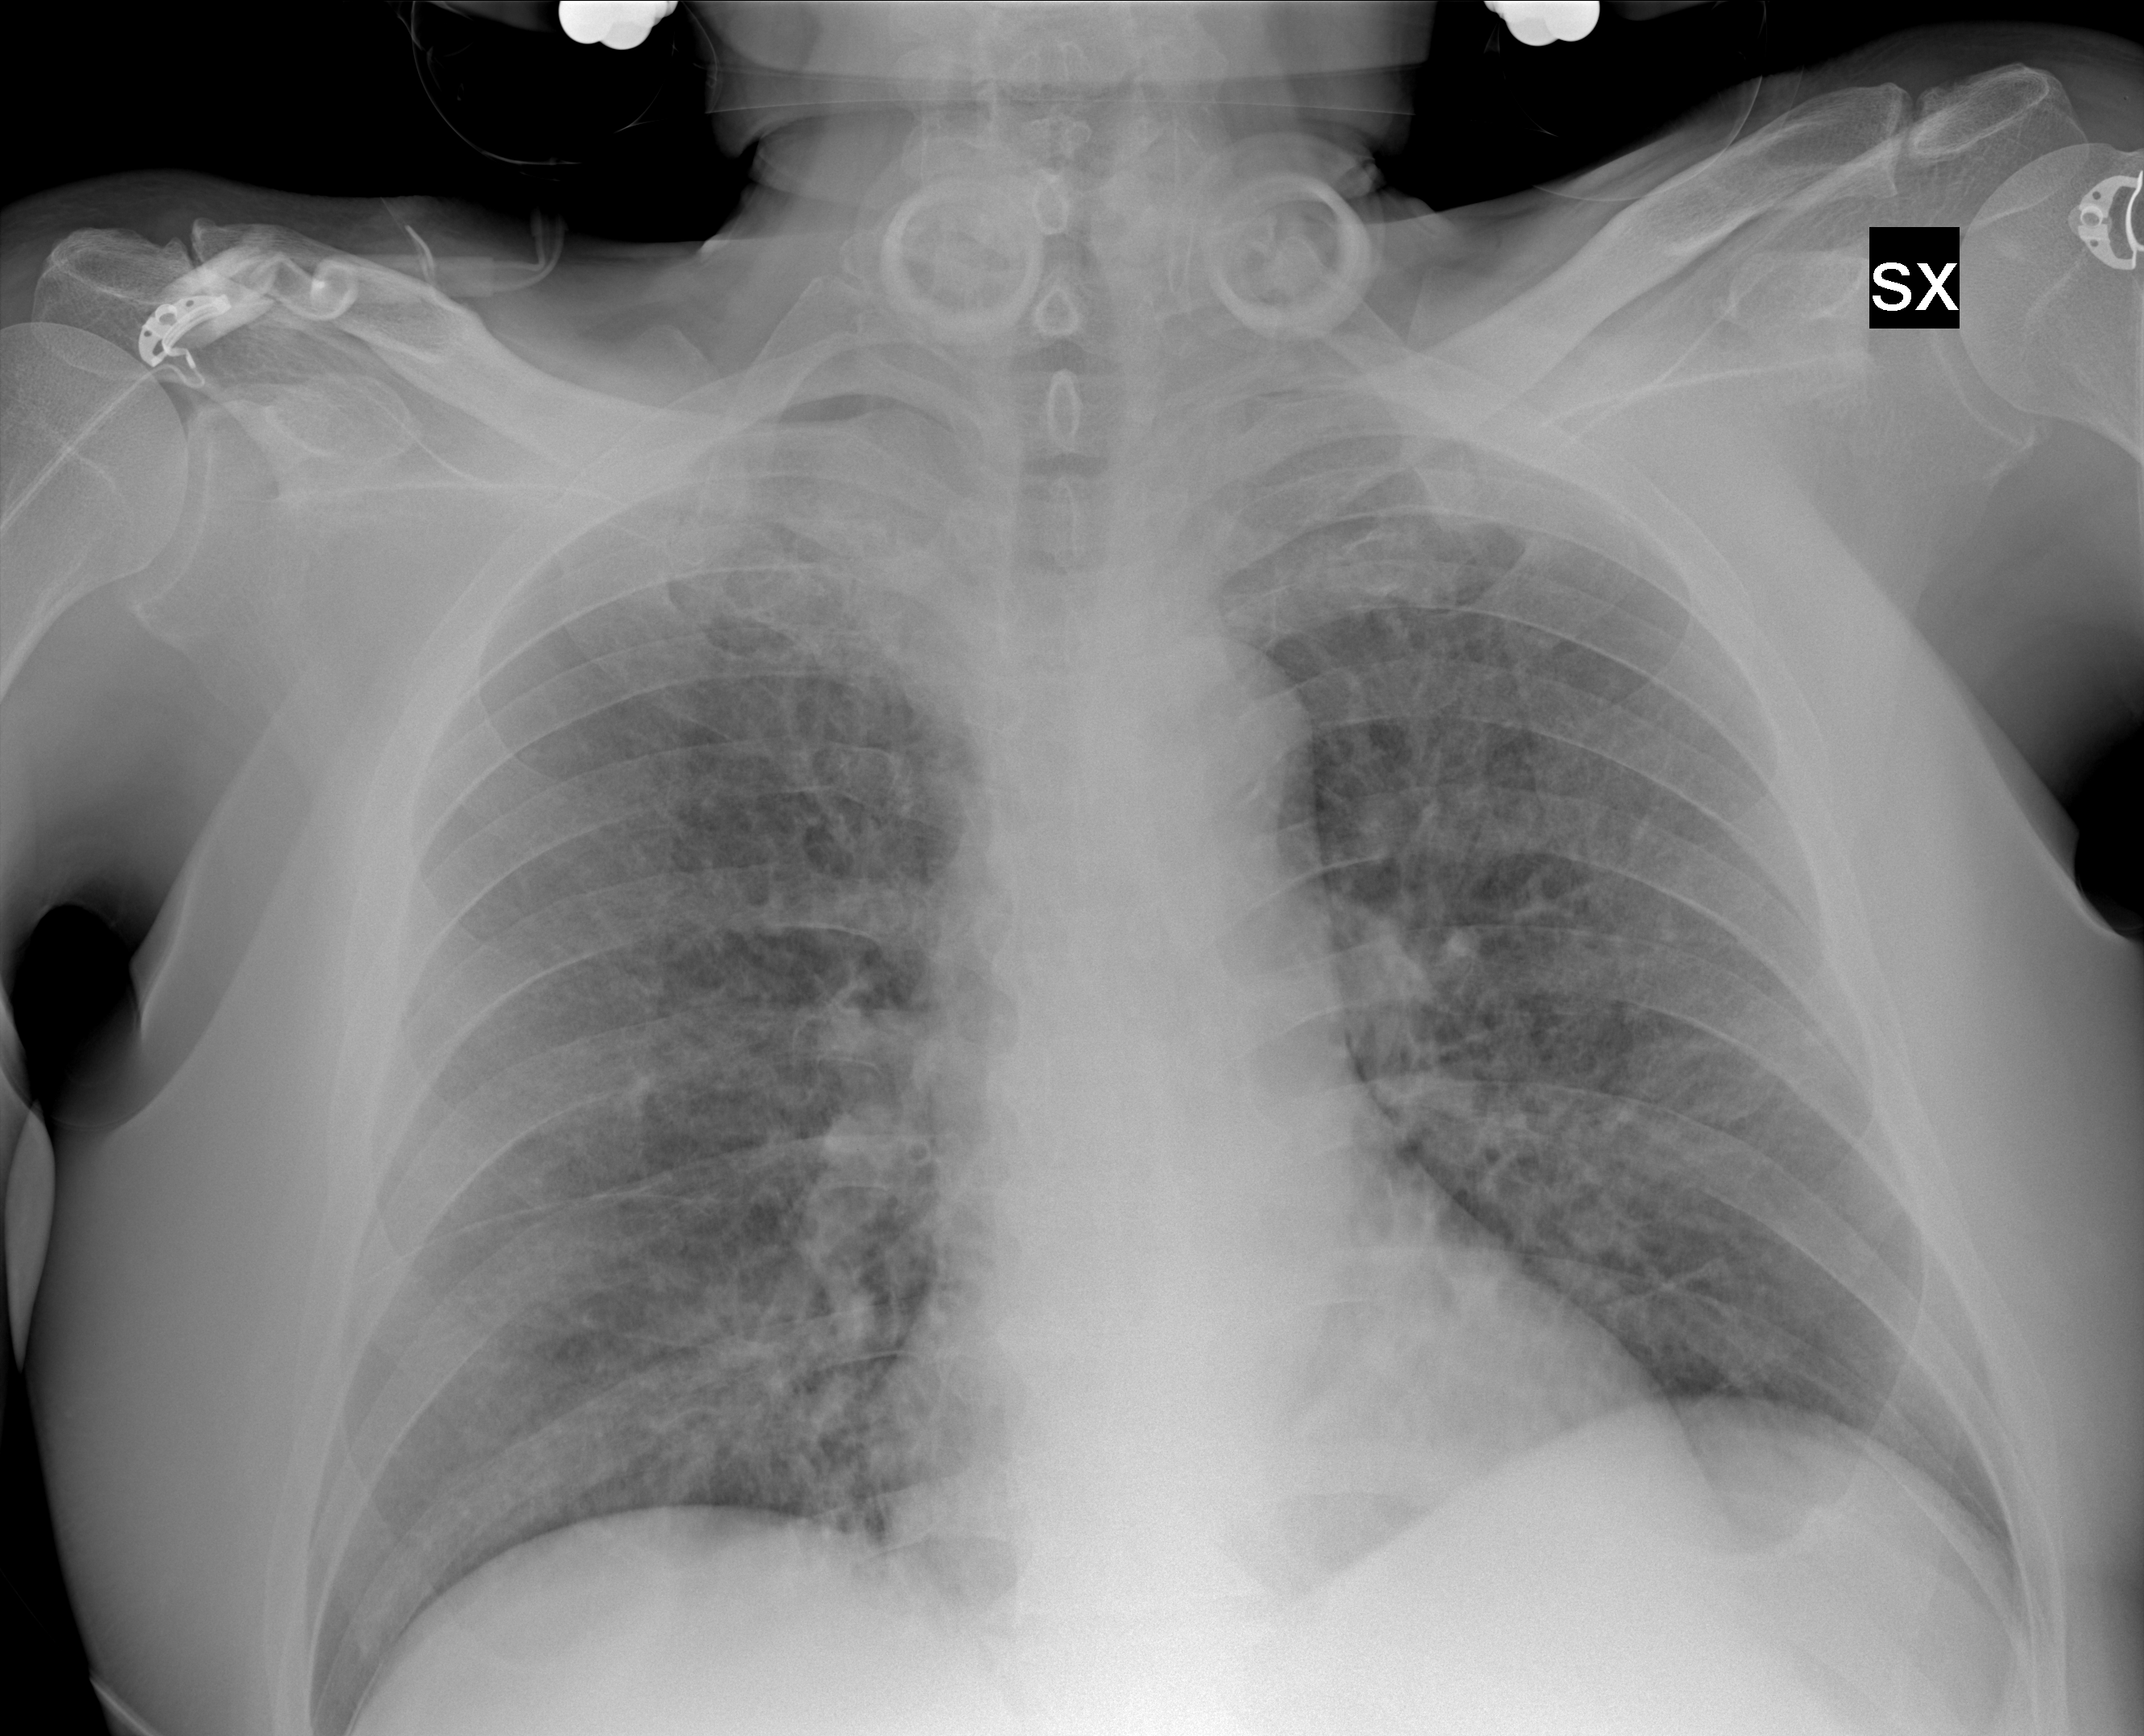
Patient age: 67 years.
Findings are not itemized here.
Study: CXR
View: anteroposterior (AP)
Patient sex: male
SARS-CoV-2 swab result: positive
Radiologists' label: no apparent lung pathology